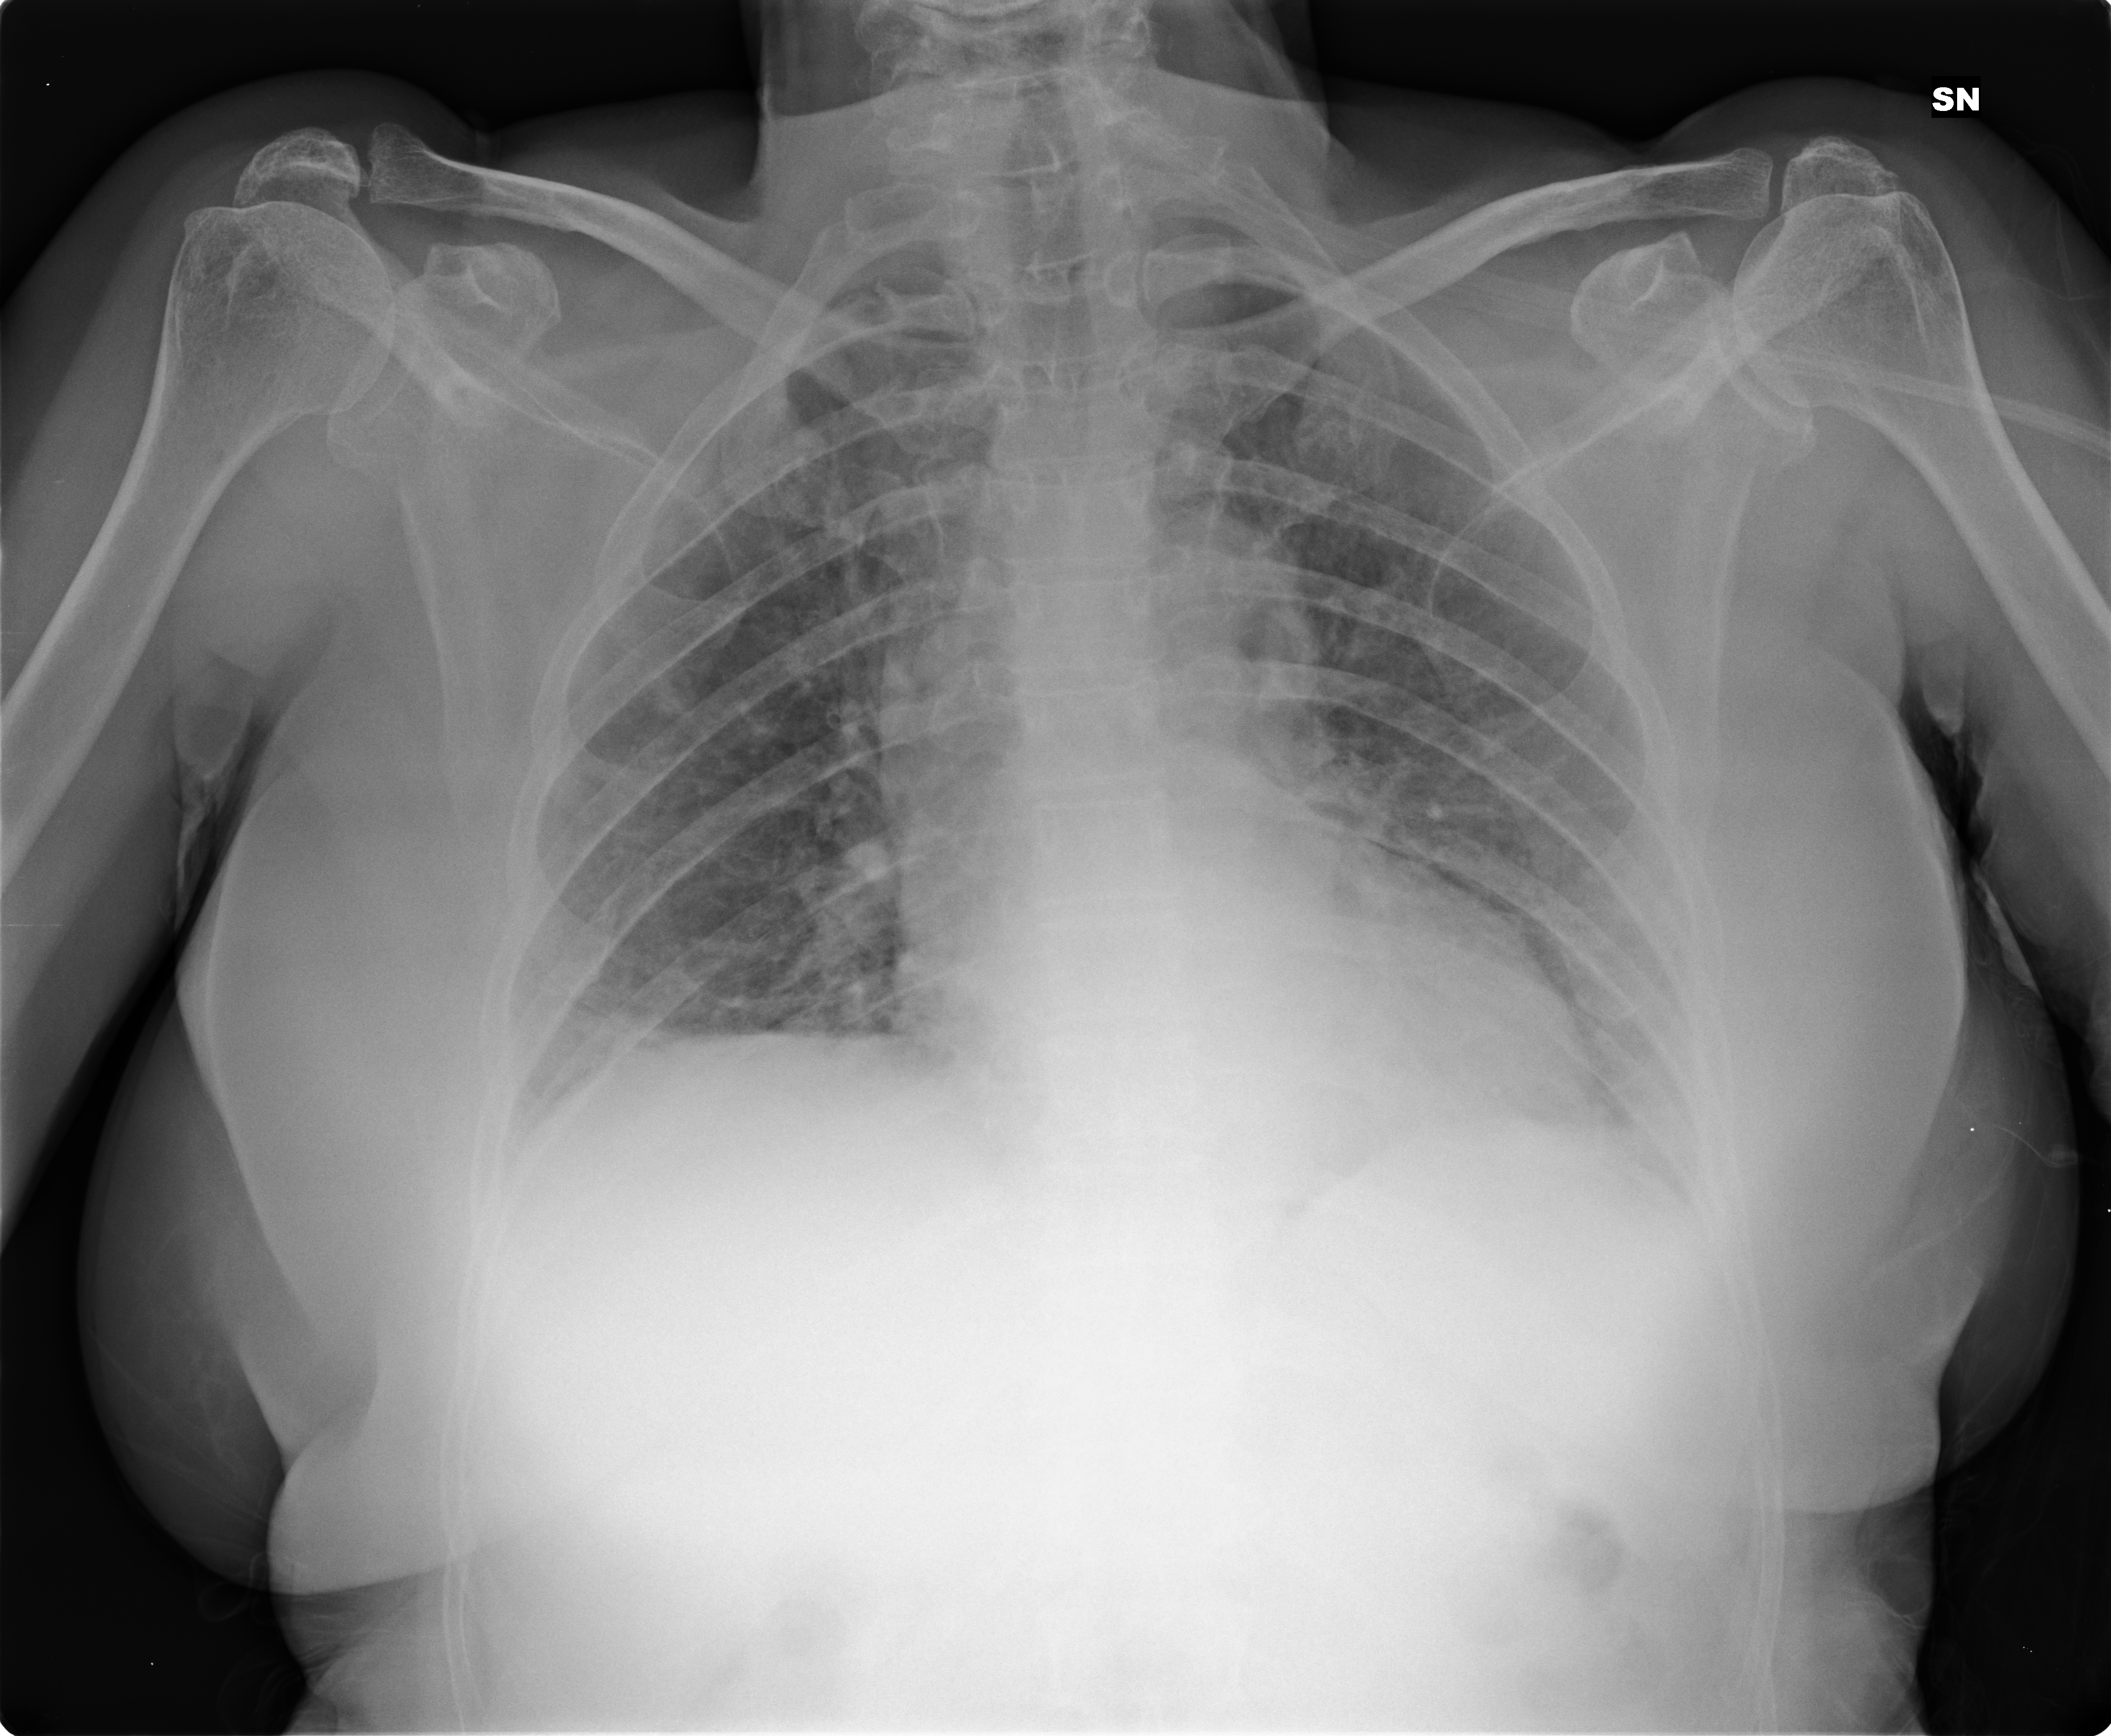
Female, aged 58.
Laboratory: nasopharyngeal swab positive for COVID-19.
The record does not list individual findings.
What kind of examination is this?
Chest X-ray.
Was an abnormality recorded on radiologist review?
Yes. On radiologist review, at least one radiological finding was present.